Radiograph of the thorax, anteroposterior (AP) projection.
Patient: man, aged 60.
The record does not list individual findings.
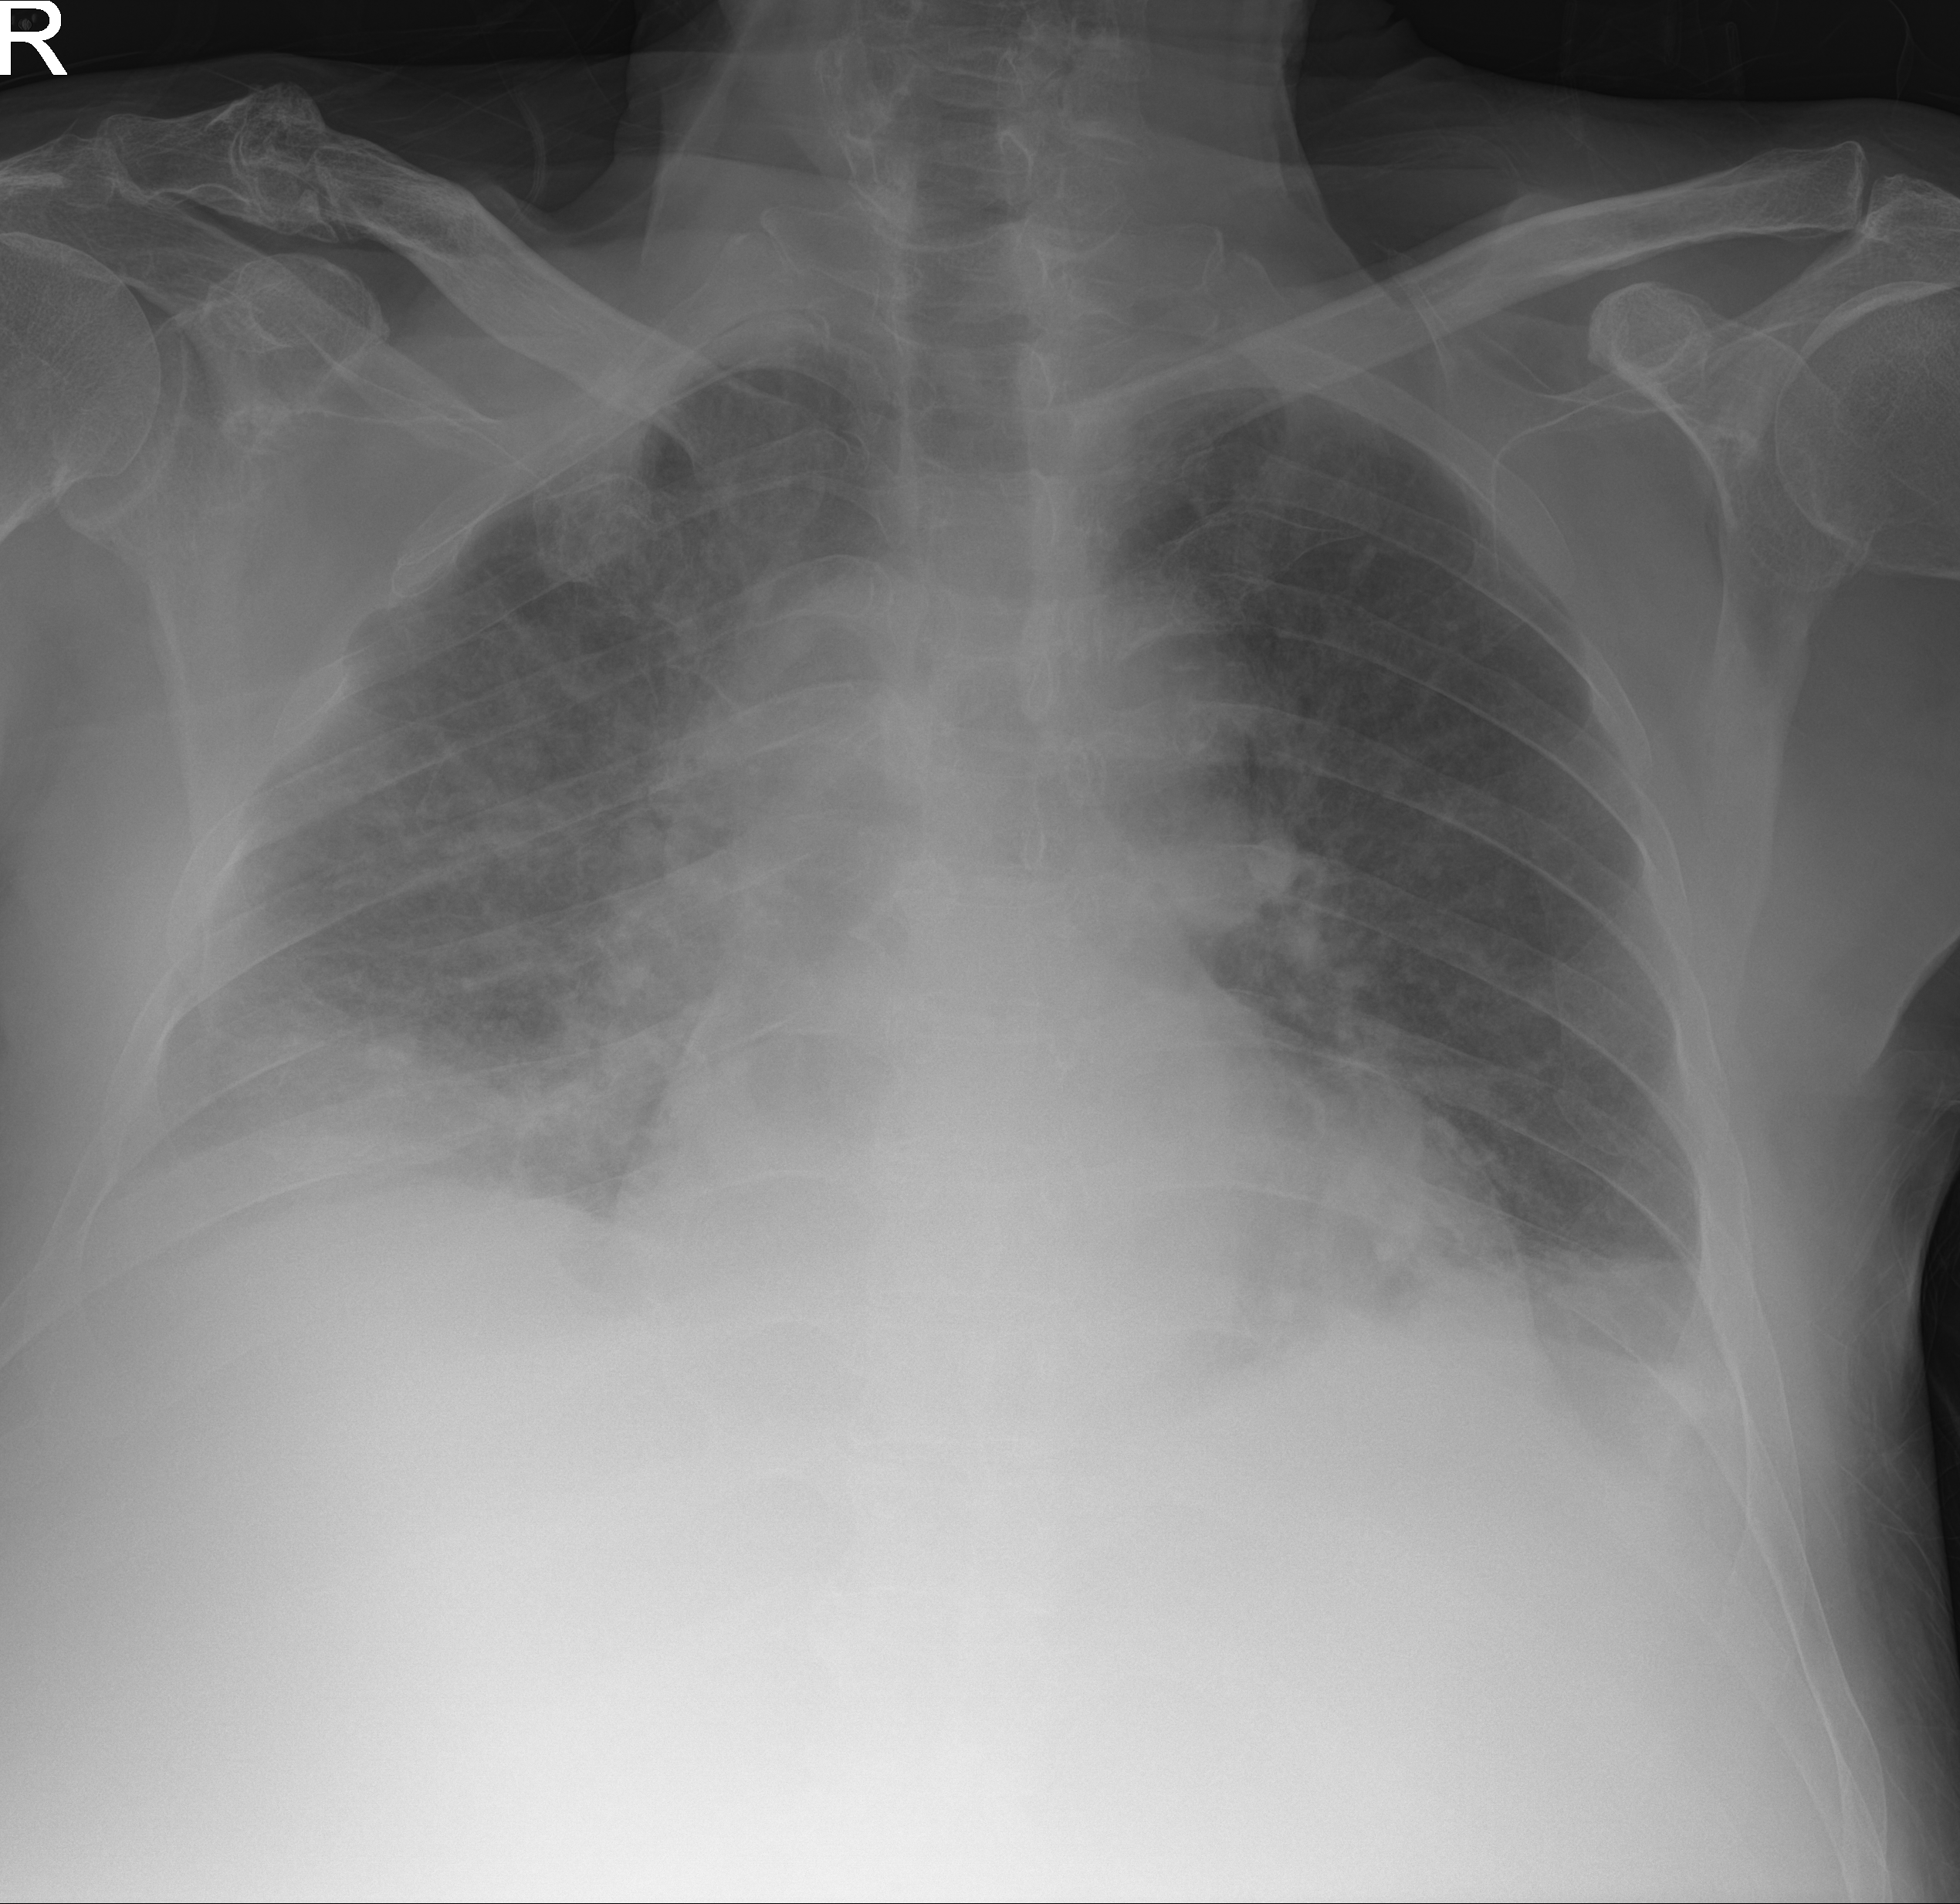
The patient's COVID-19 swab test came back positive.